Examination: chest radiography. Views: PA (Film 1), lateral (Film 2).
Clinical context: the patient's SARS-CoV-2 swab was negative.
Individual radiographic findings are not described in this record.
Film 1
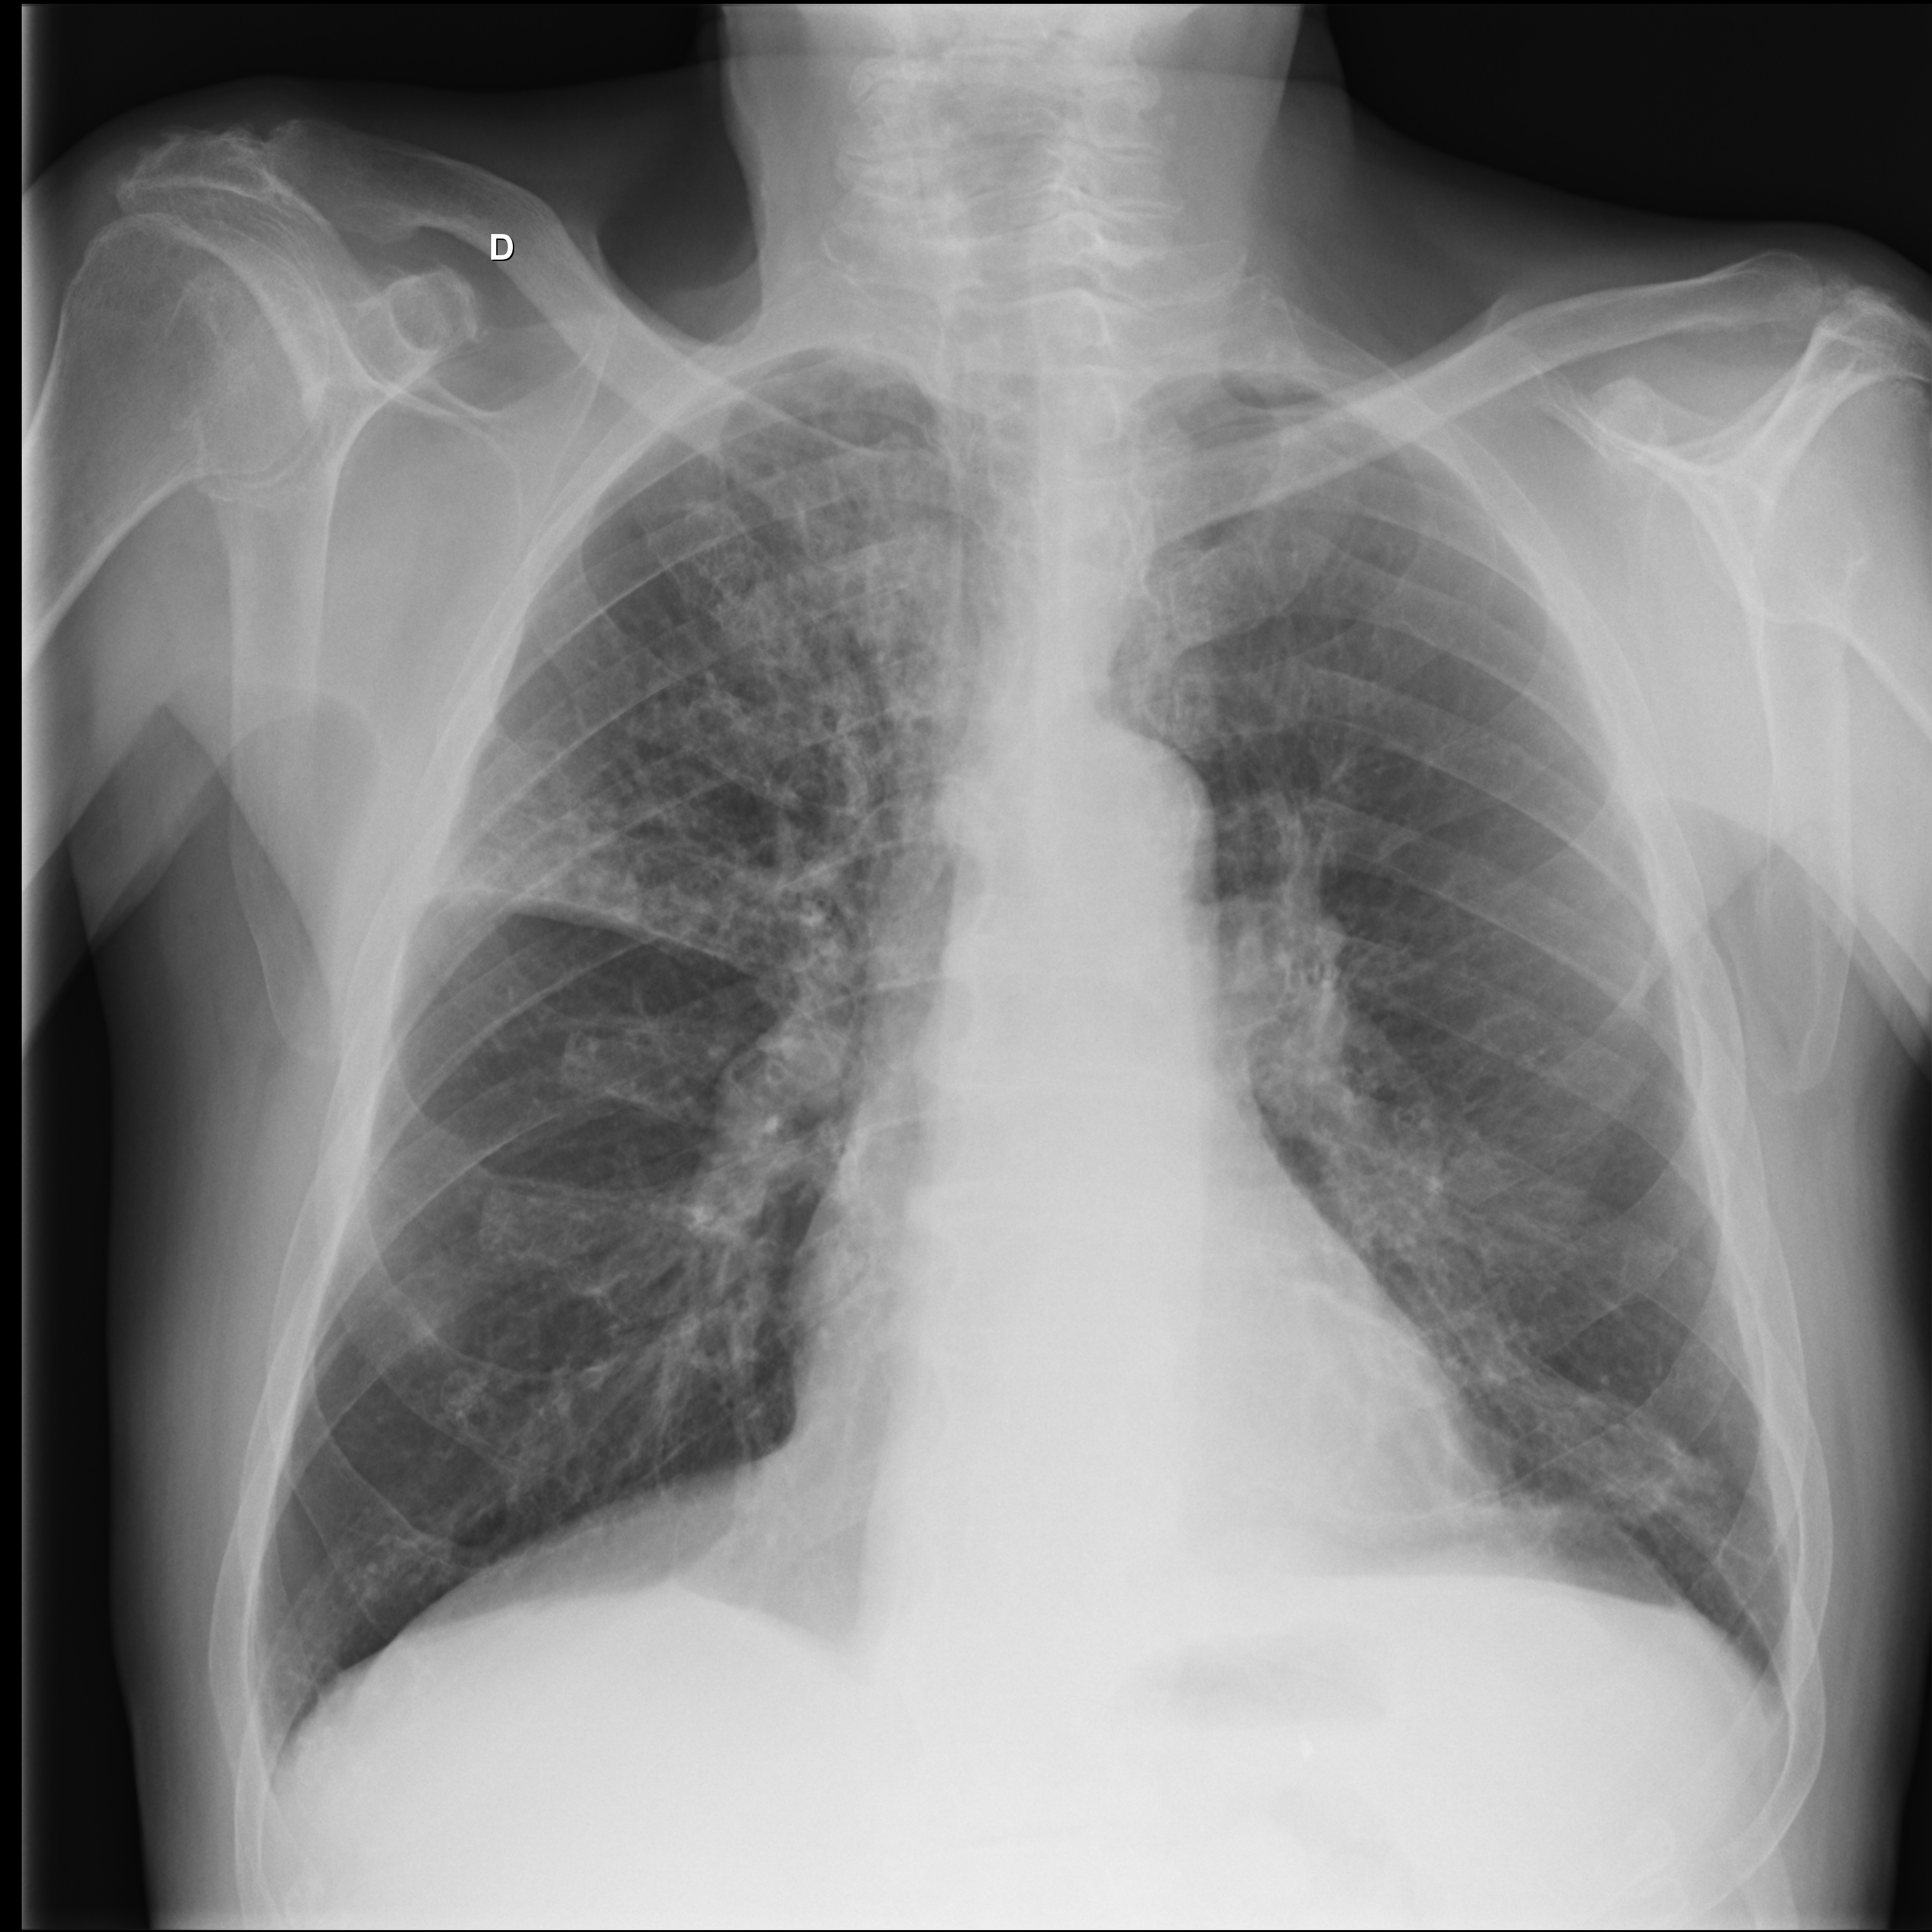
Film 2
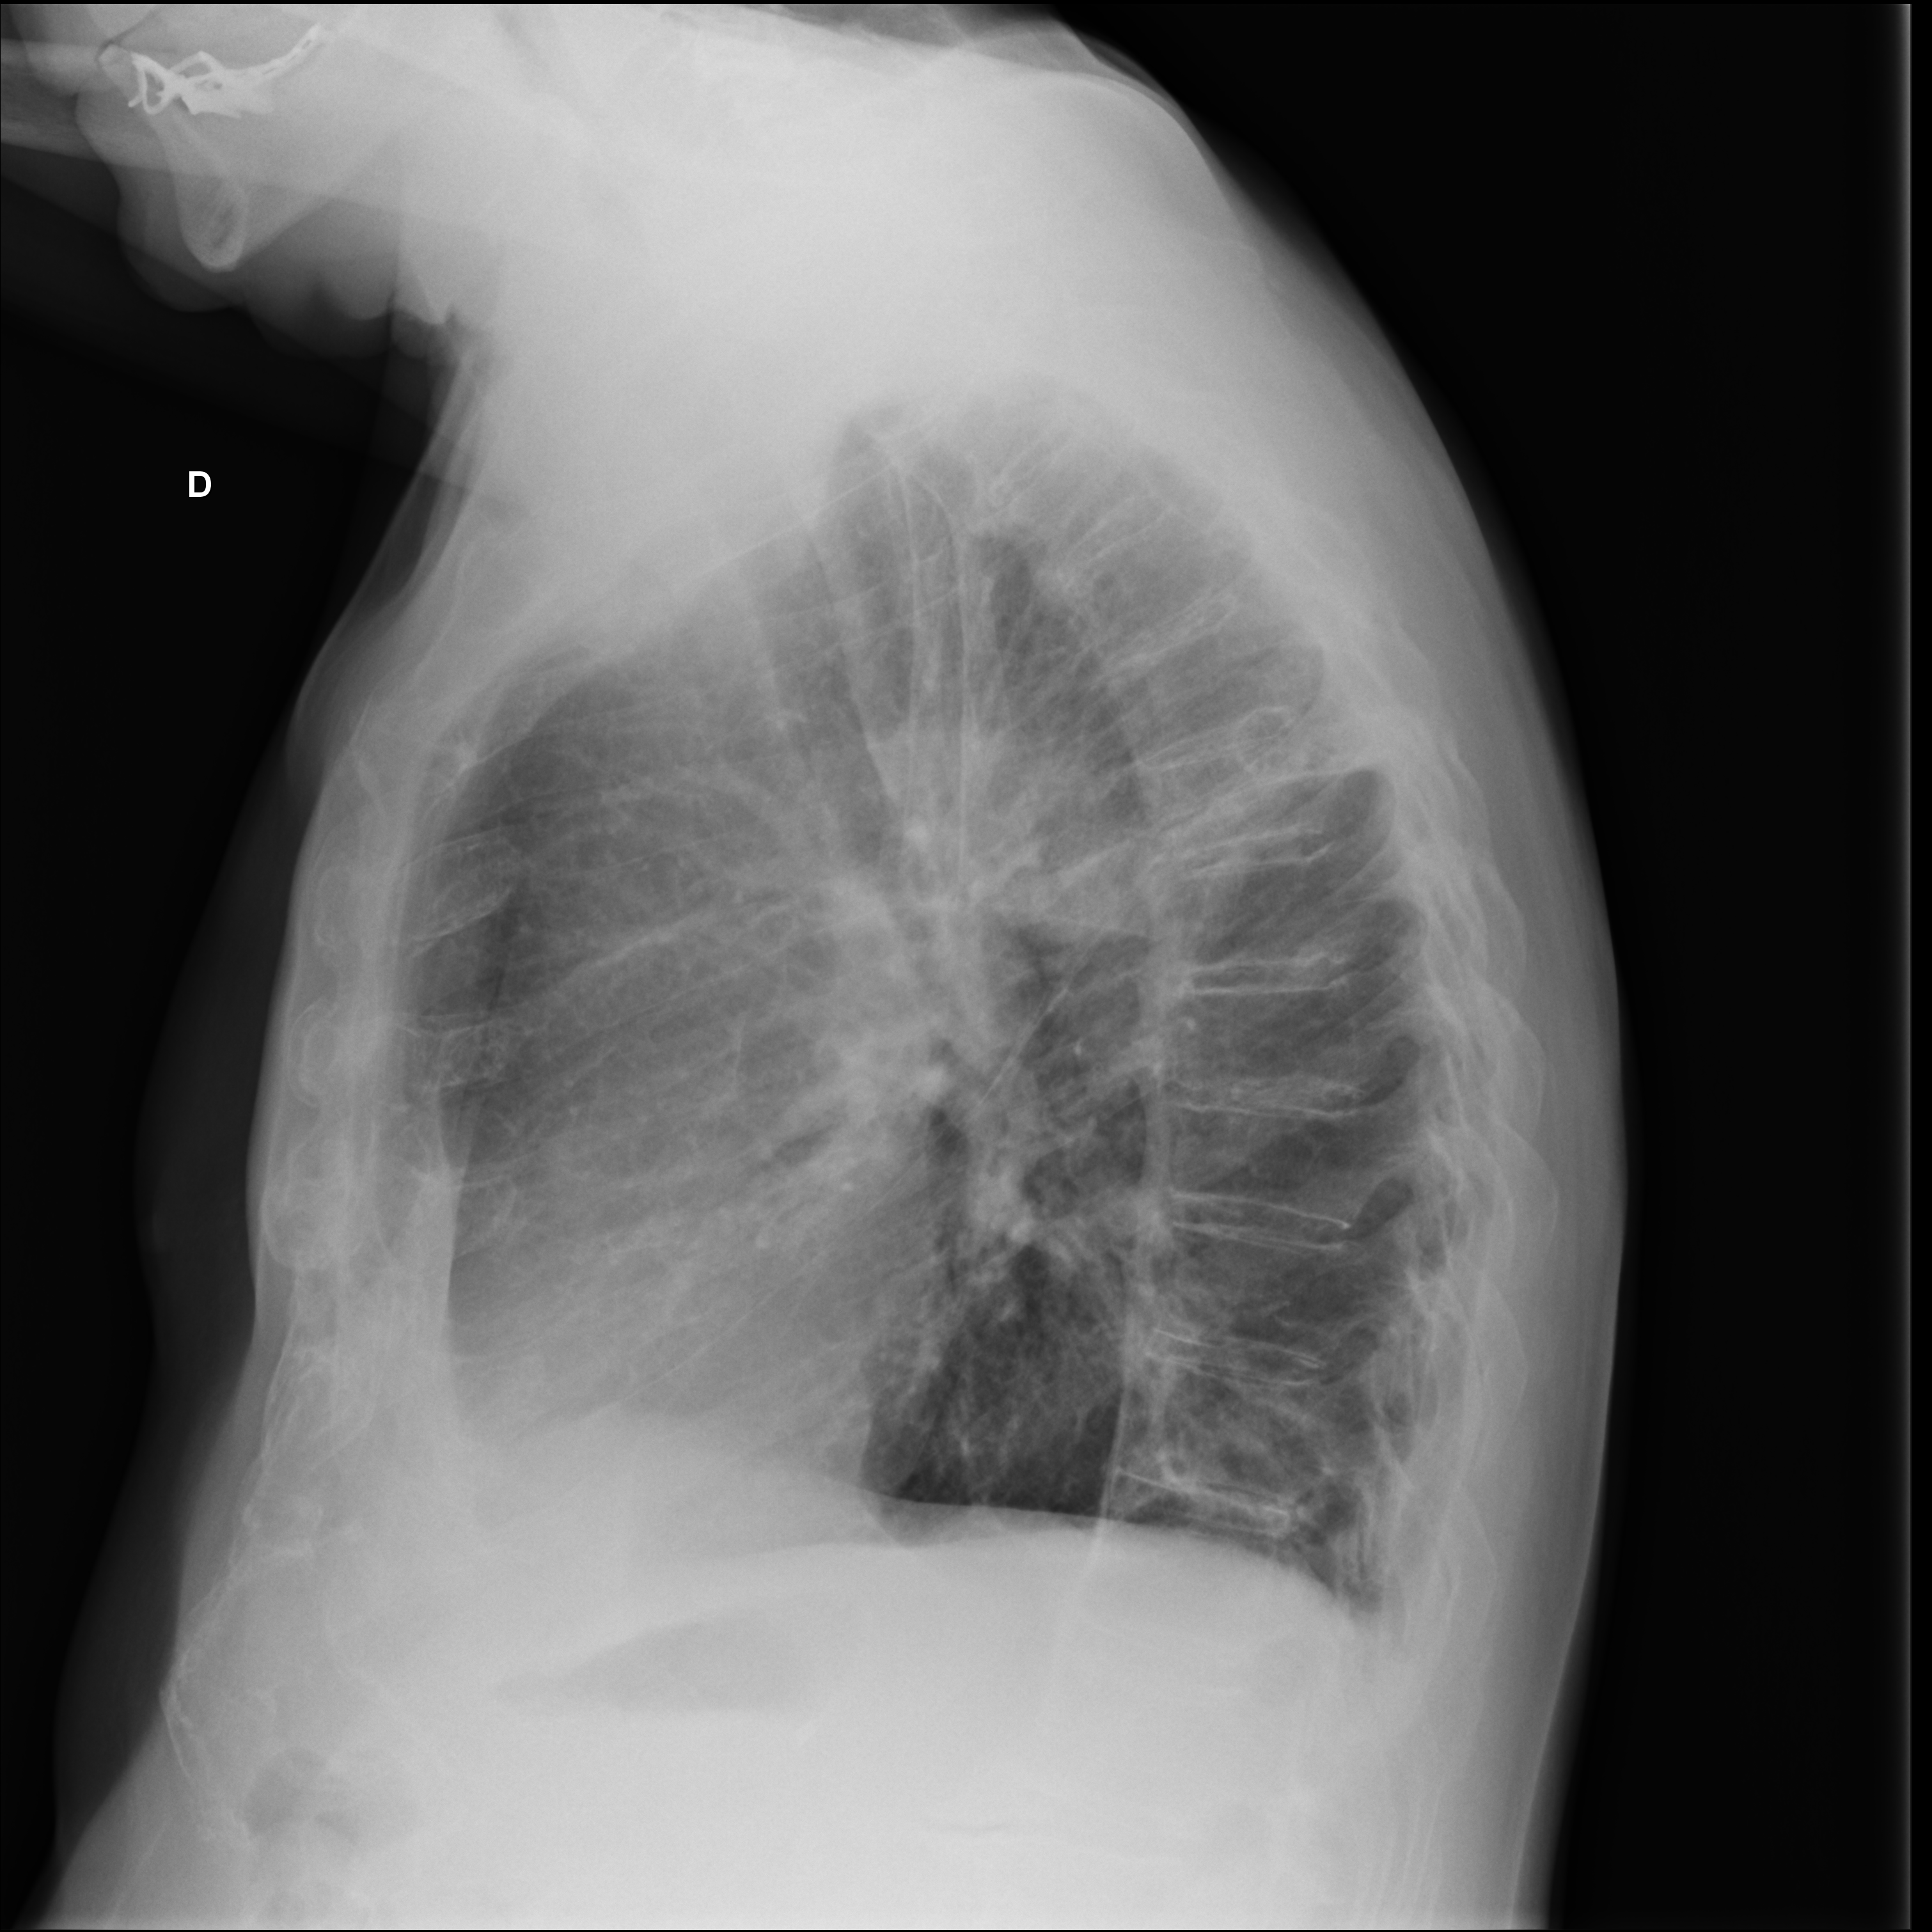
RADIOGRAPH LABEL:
Radiological finding recorded.